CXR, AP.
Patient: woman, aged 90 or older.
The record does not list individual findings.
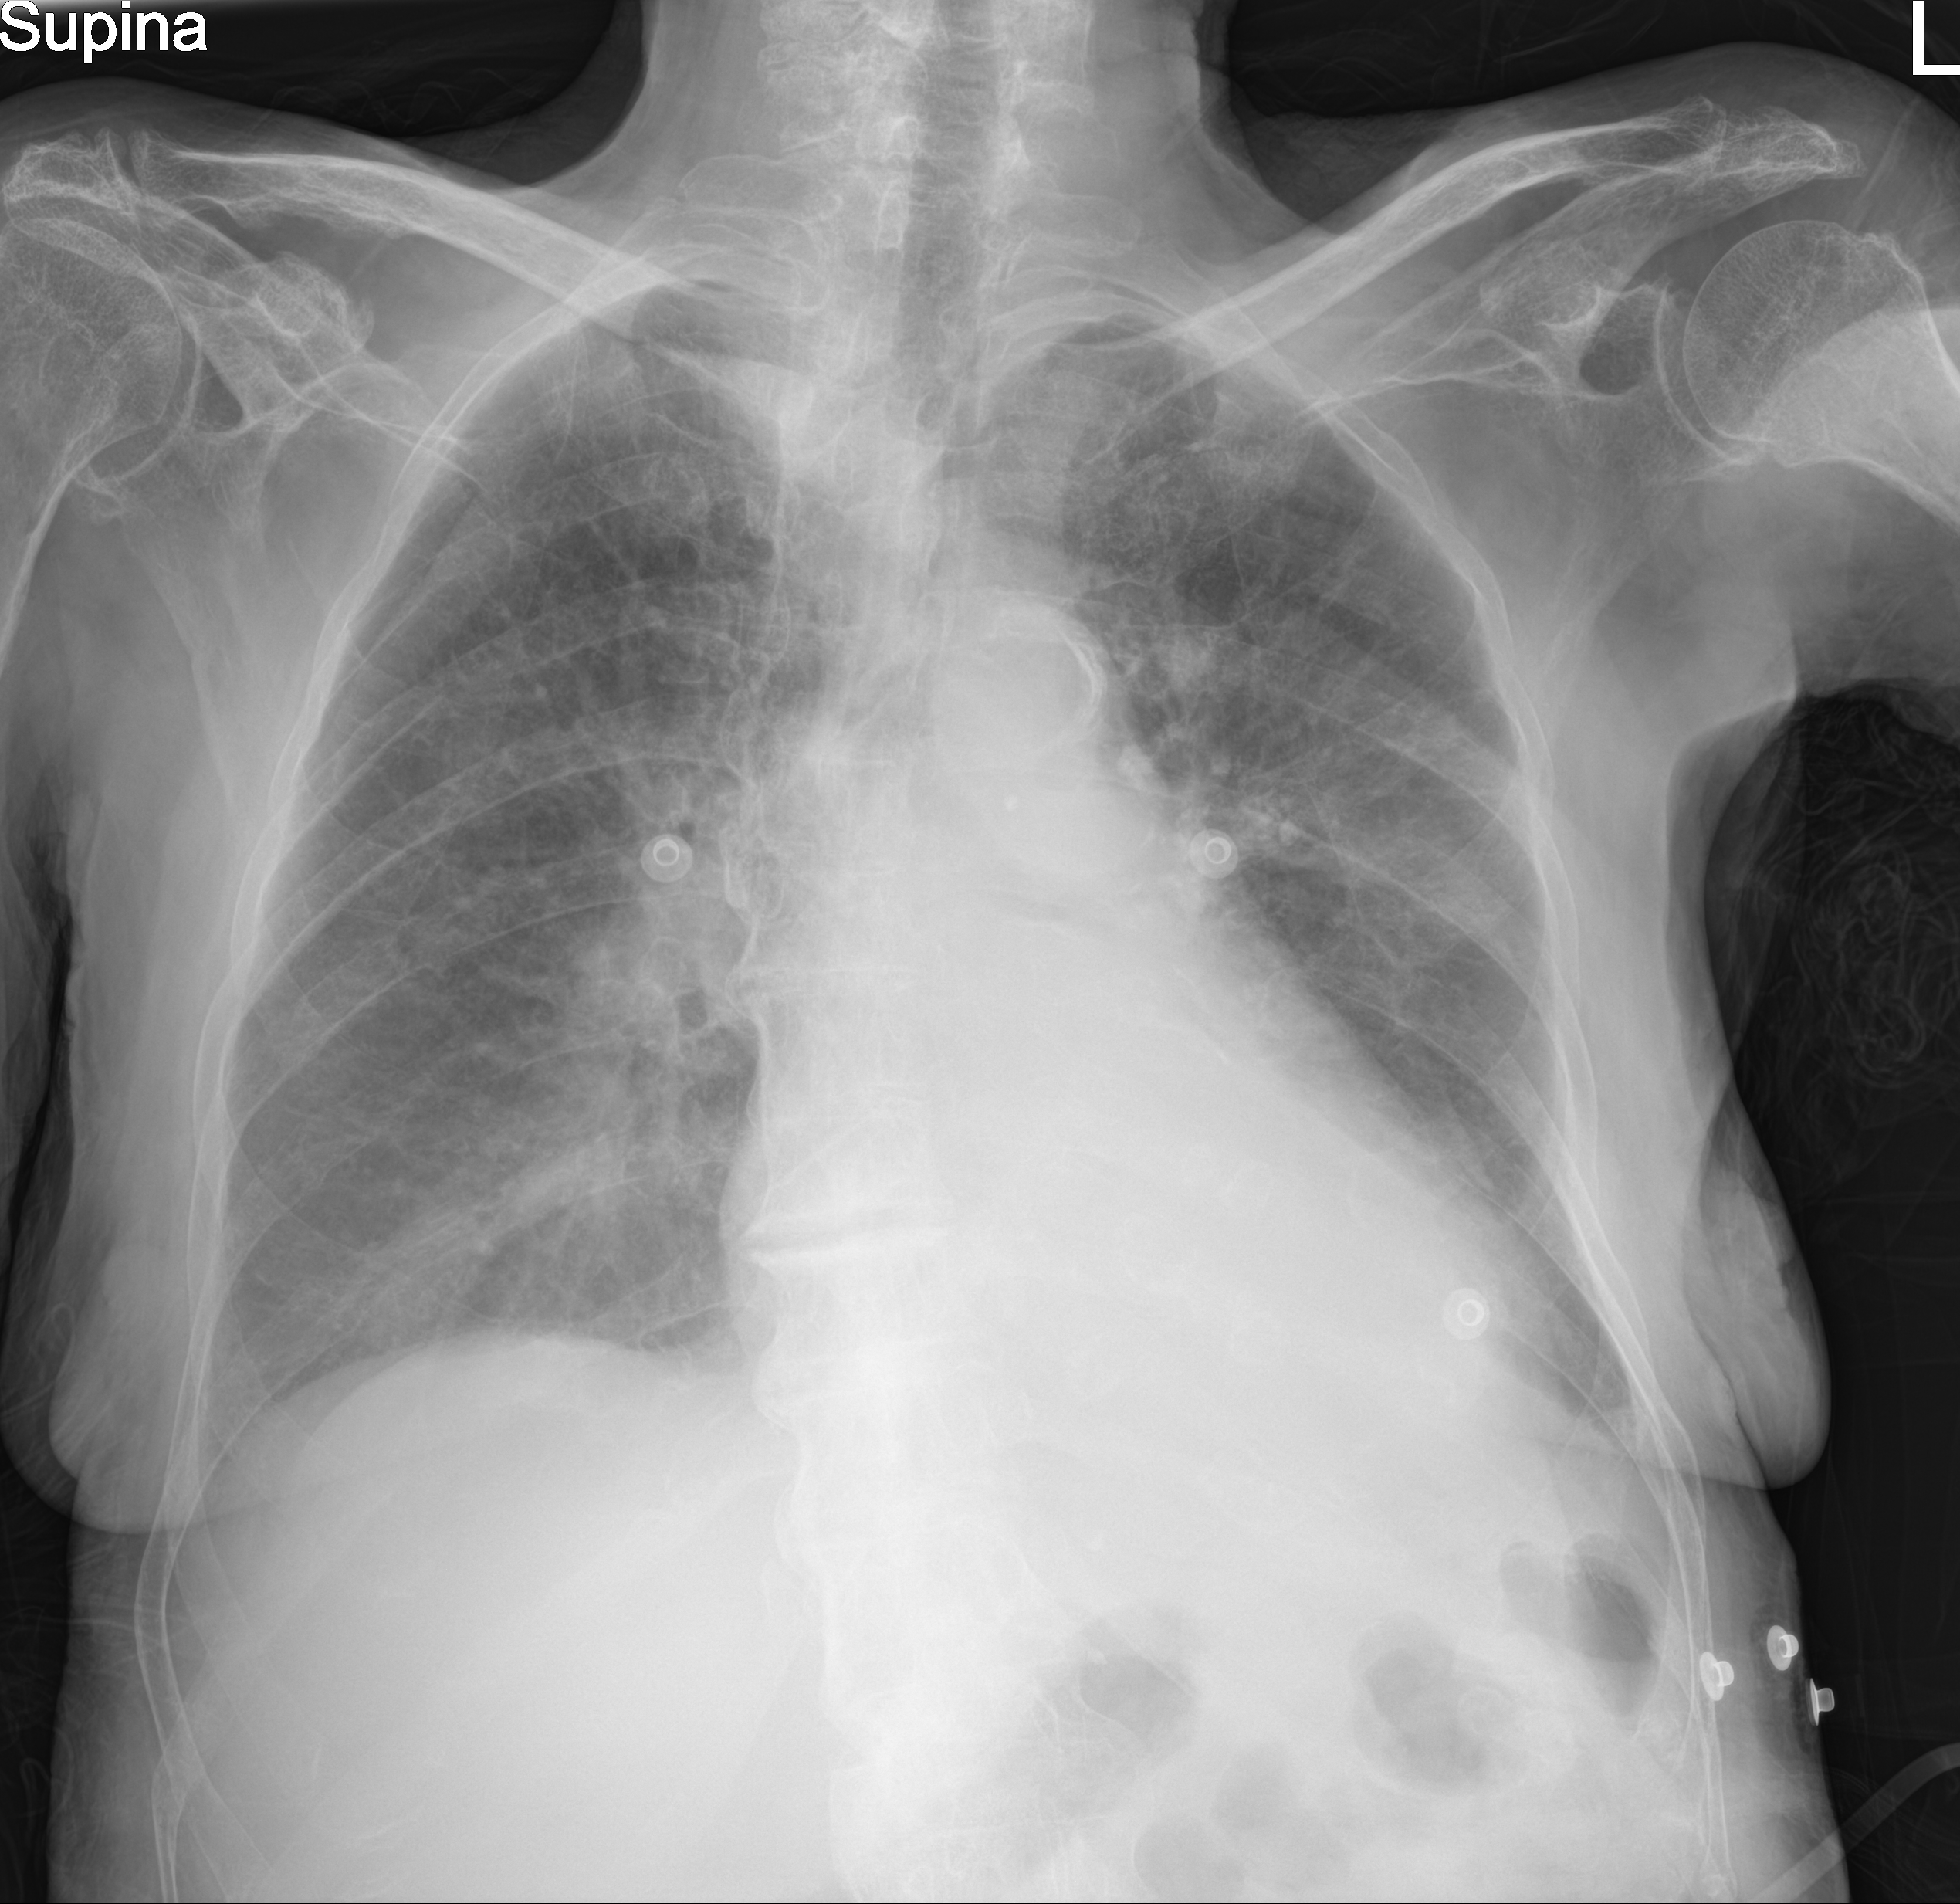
The patient's COVID-19 swab test came back positive.